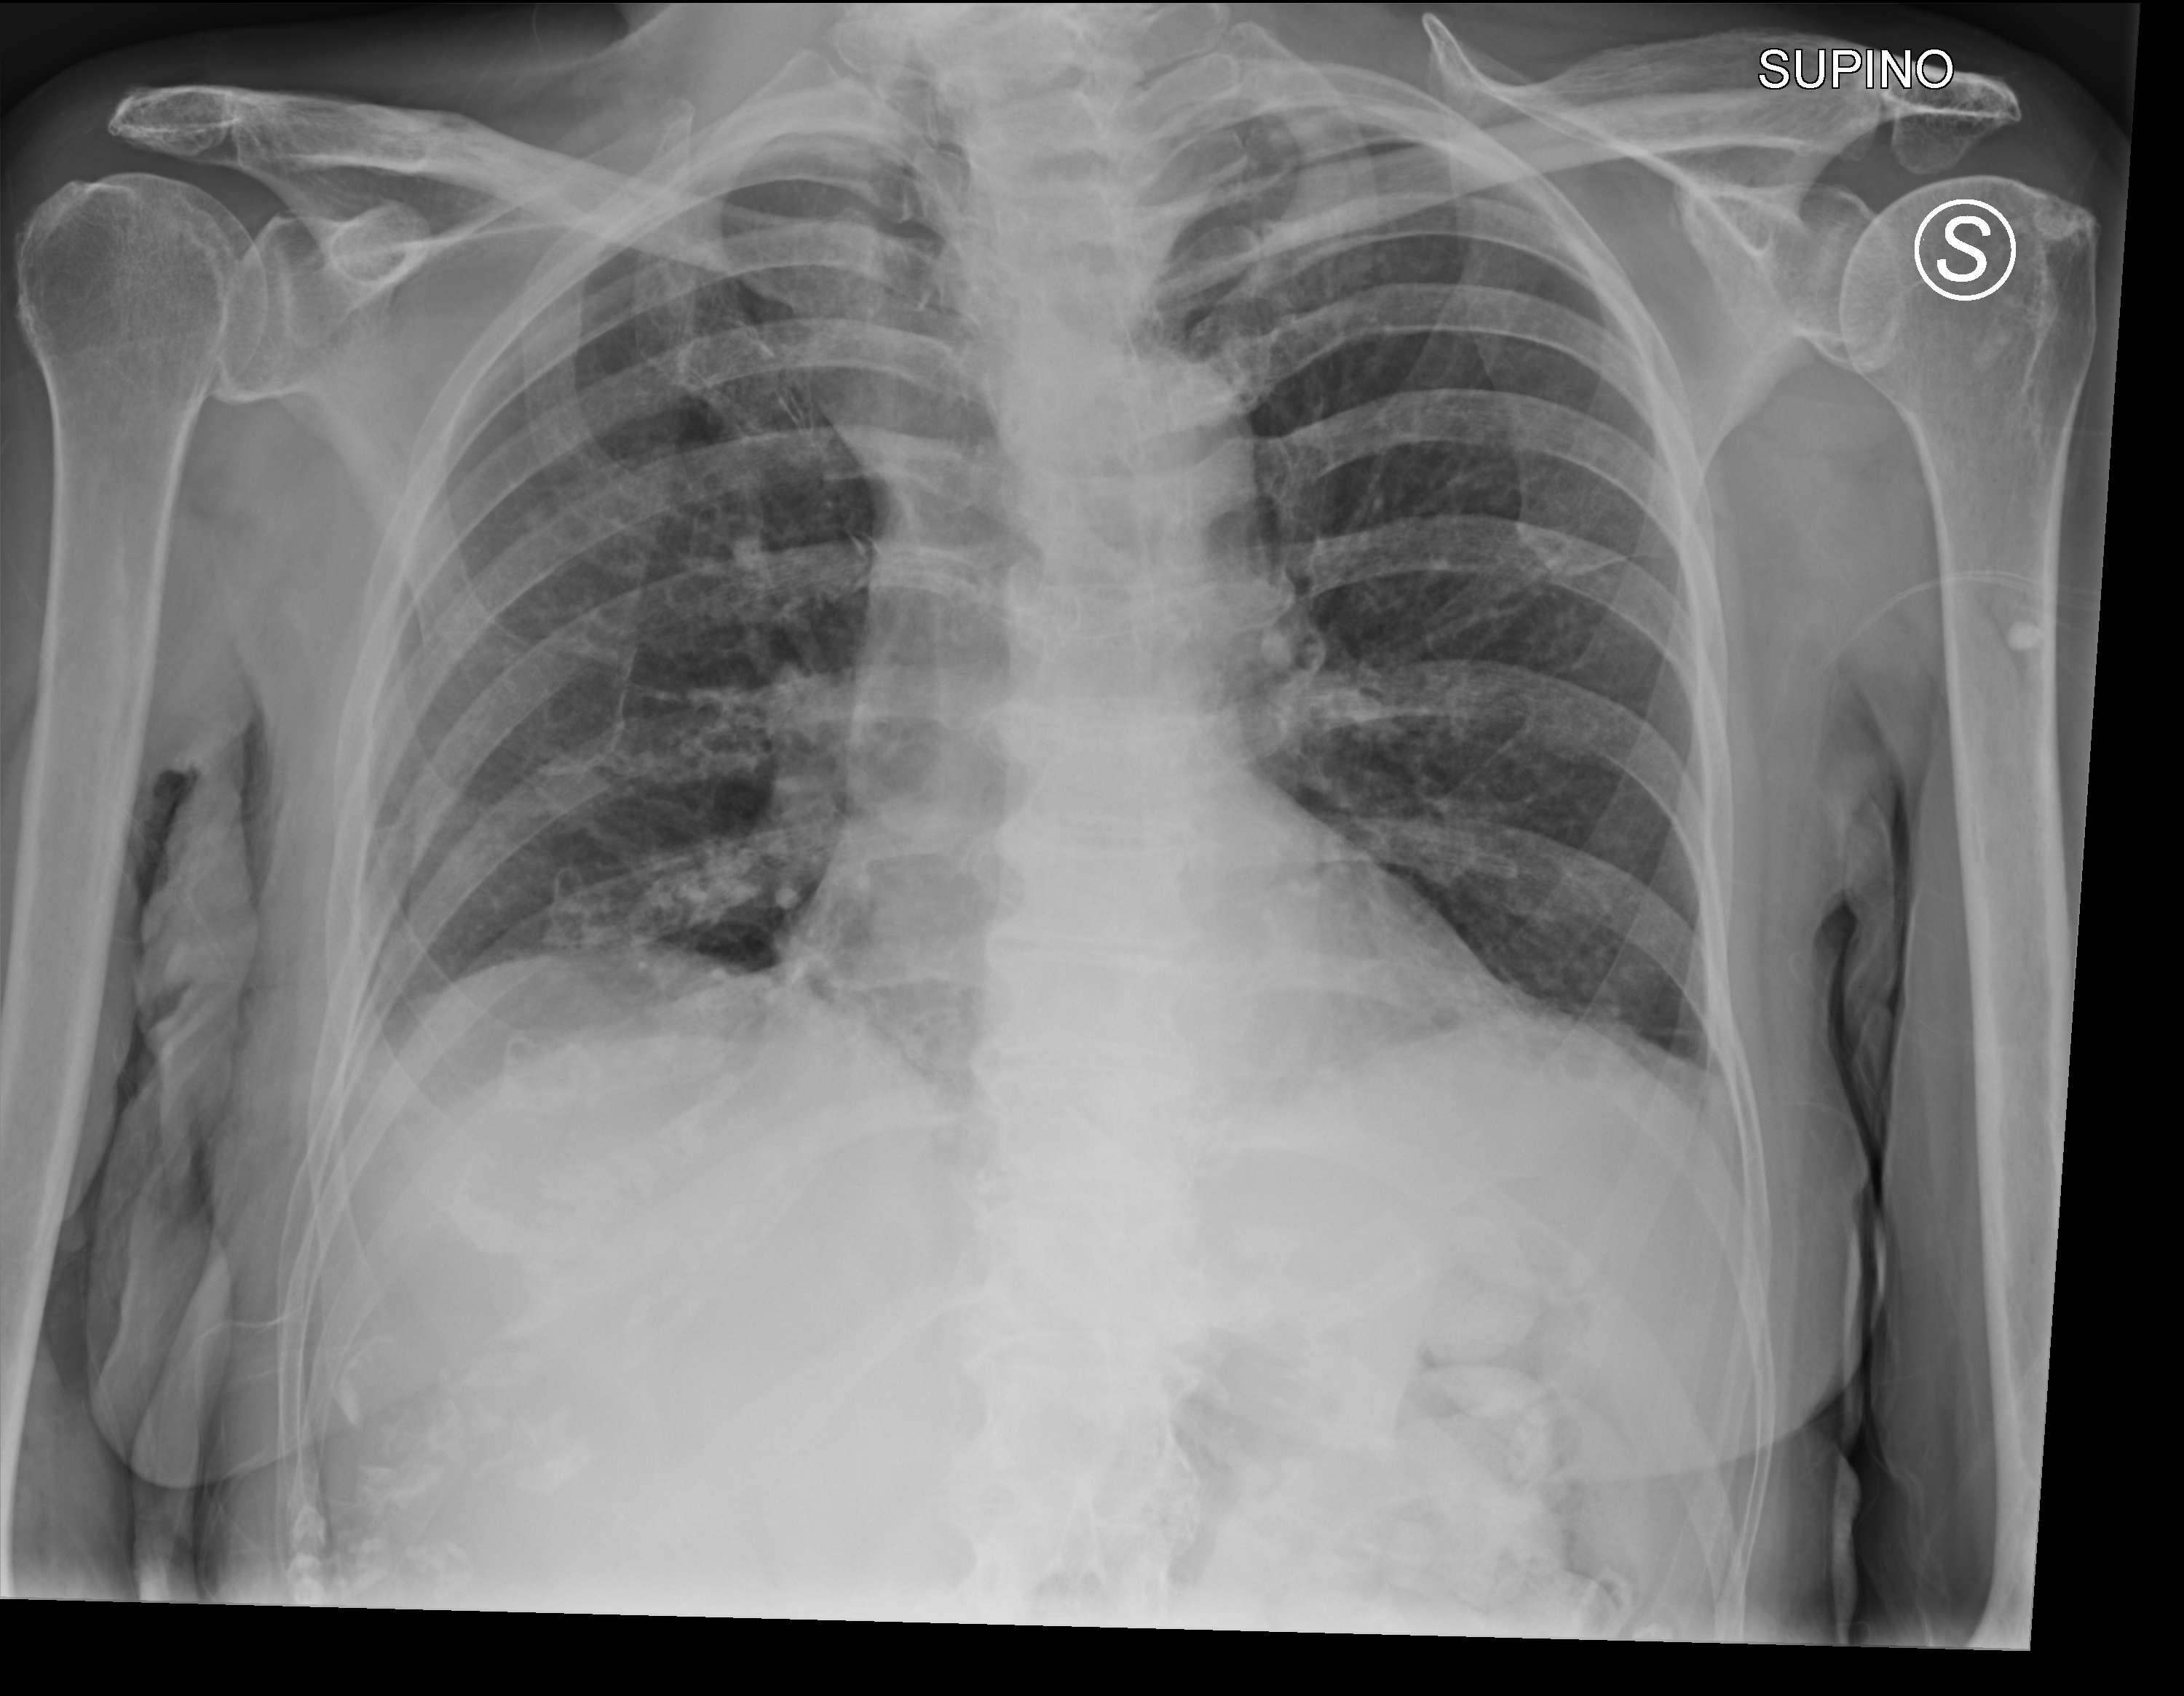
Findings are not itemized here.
Study: CXR
View: AP (anteroposterior)
SARS-CoV-2 swab result: positive (virus detected)